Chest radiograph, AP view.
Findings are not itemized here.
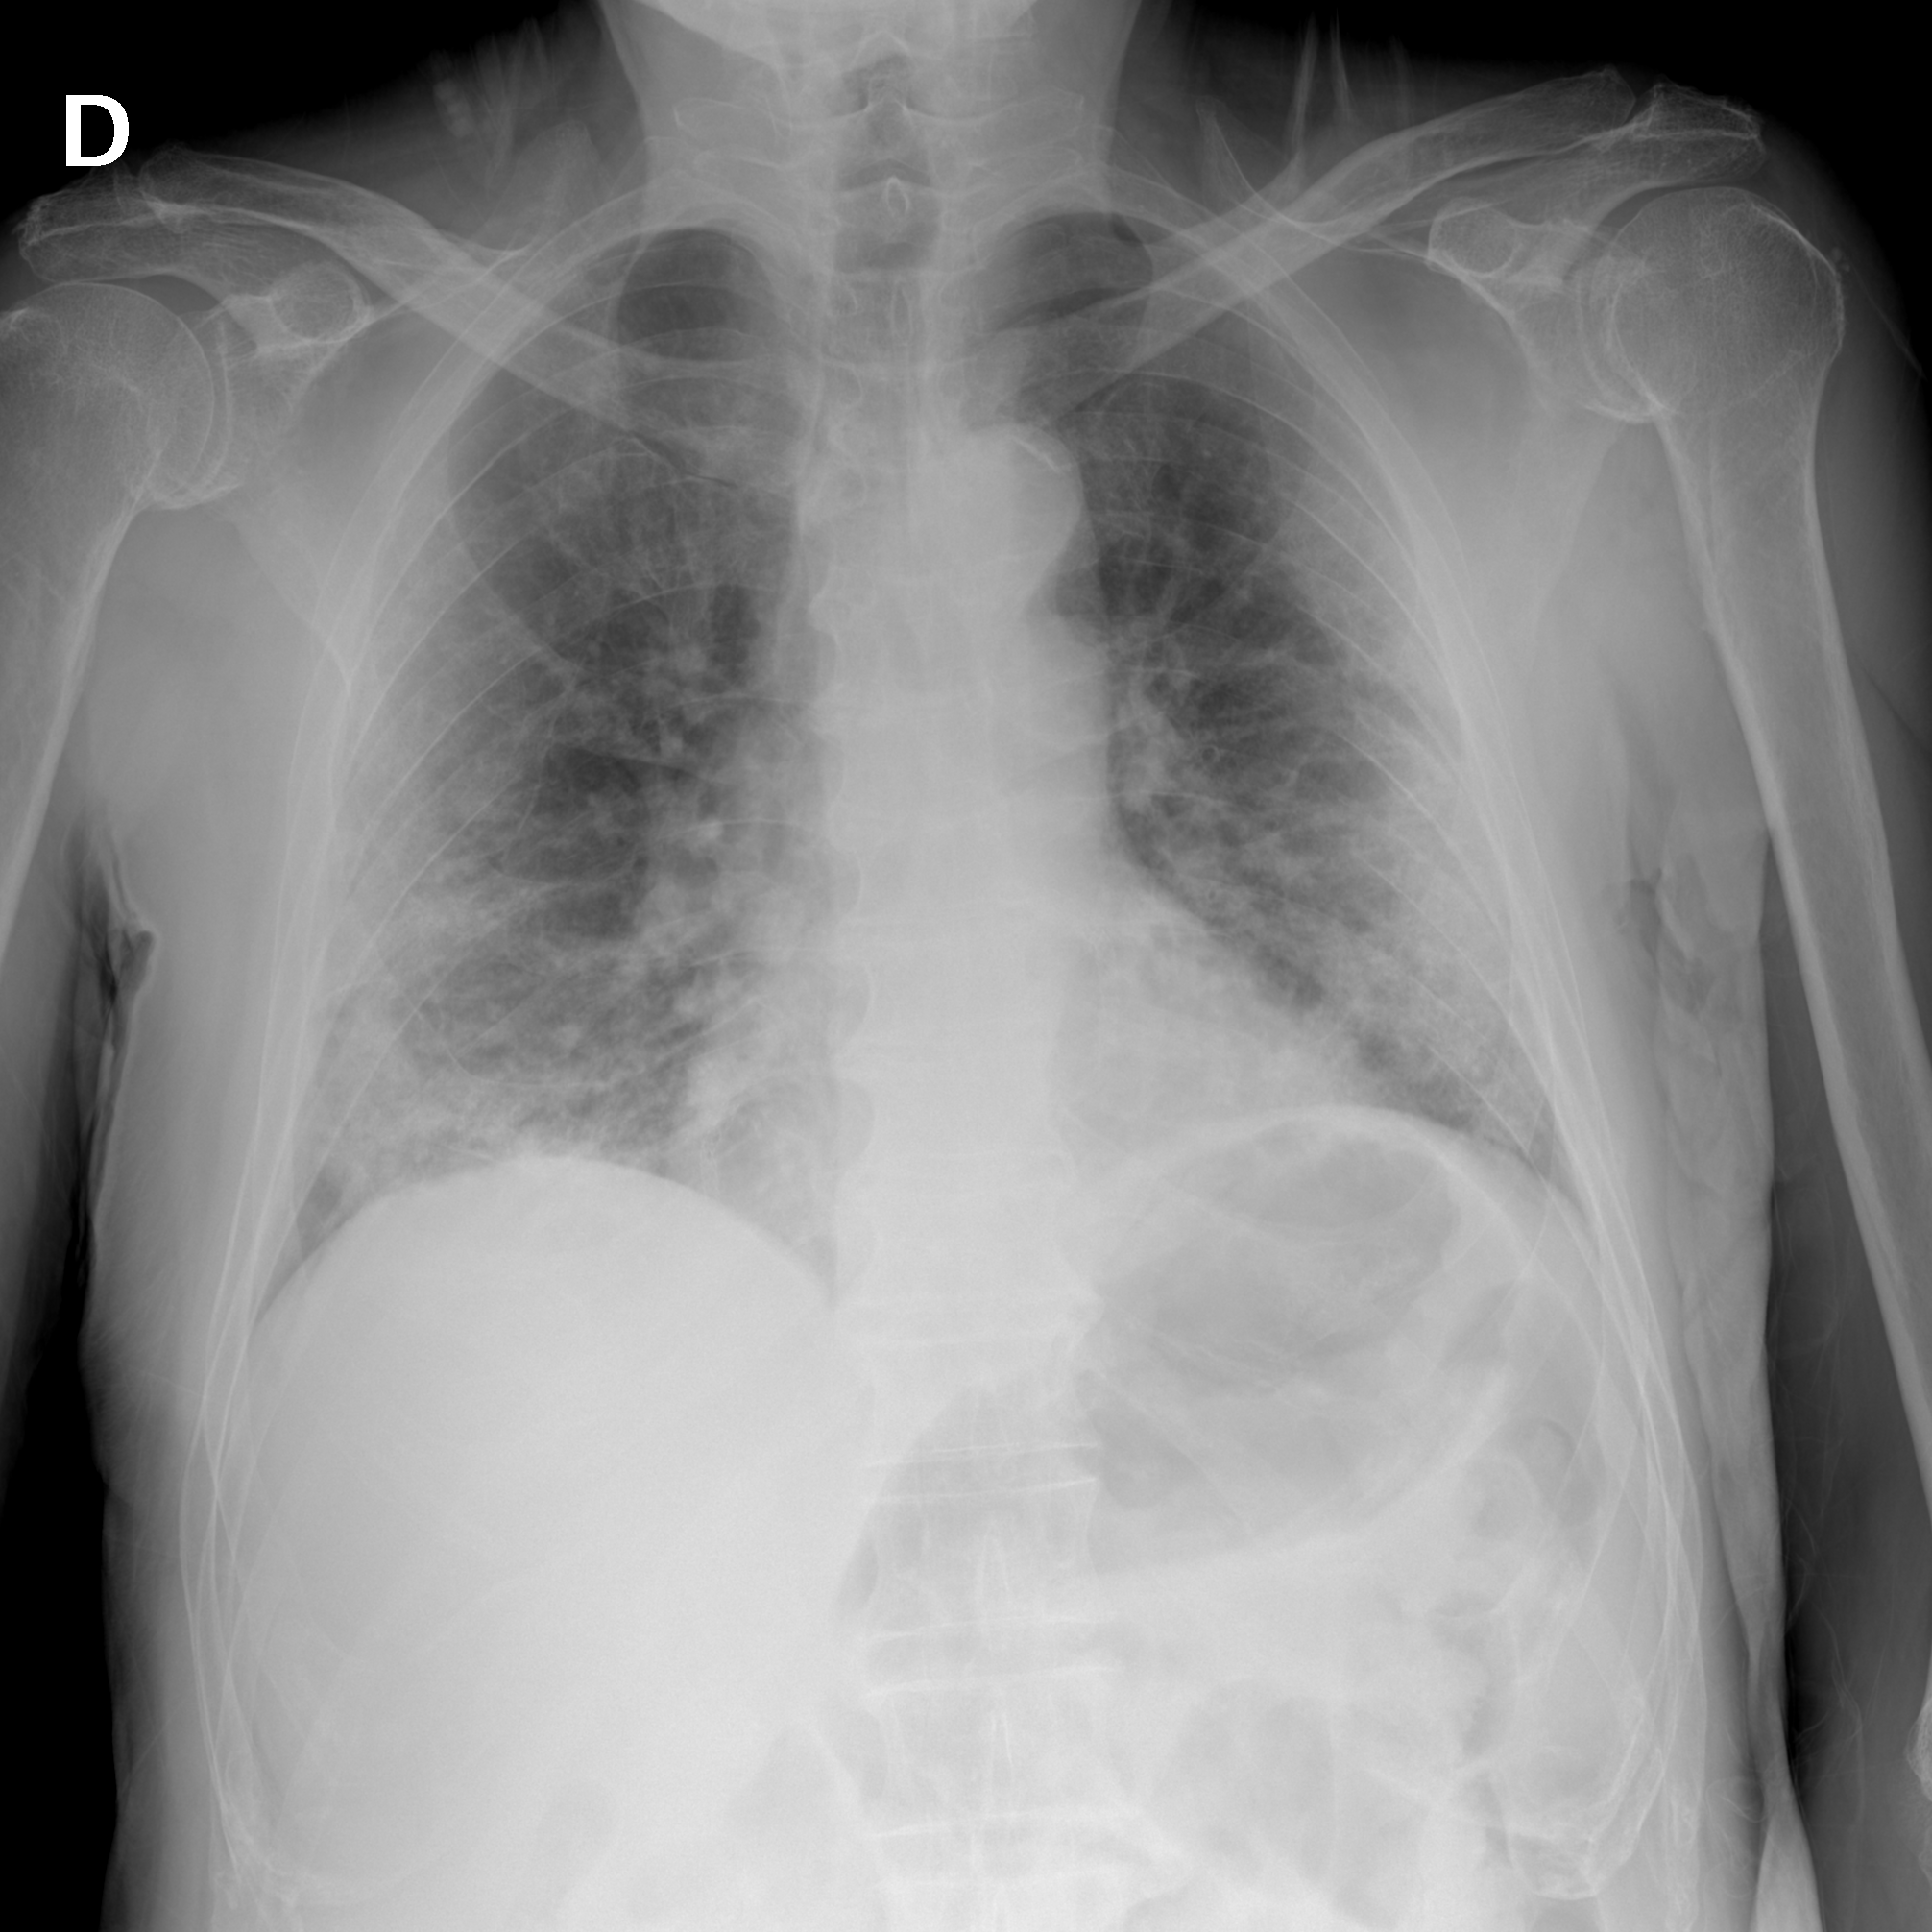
The patient tested positive for COVID-19 on a nasopharyngeal swab.